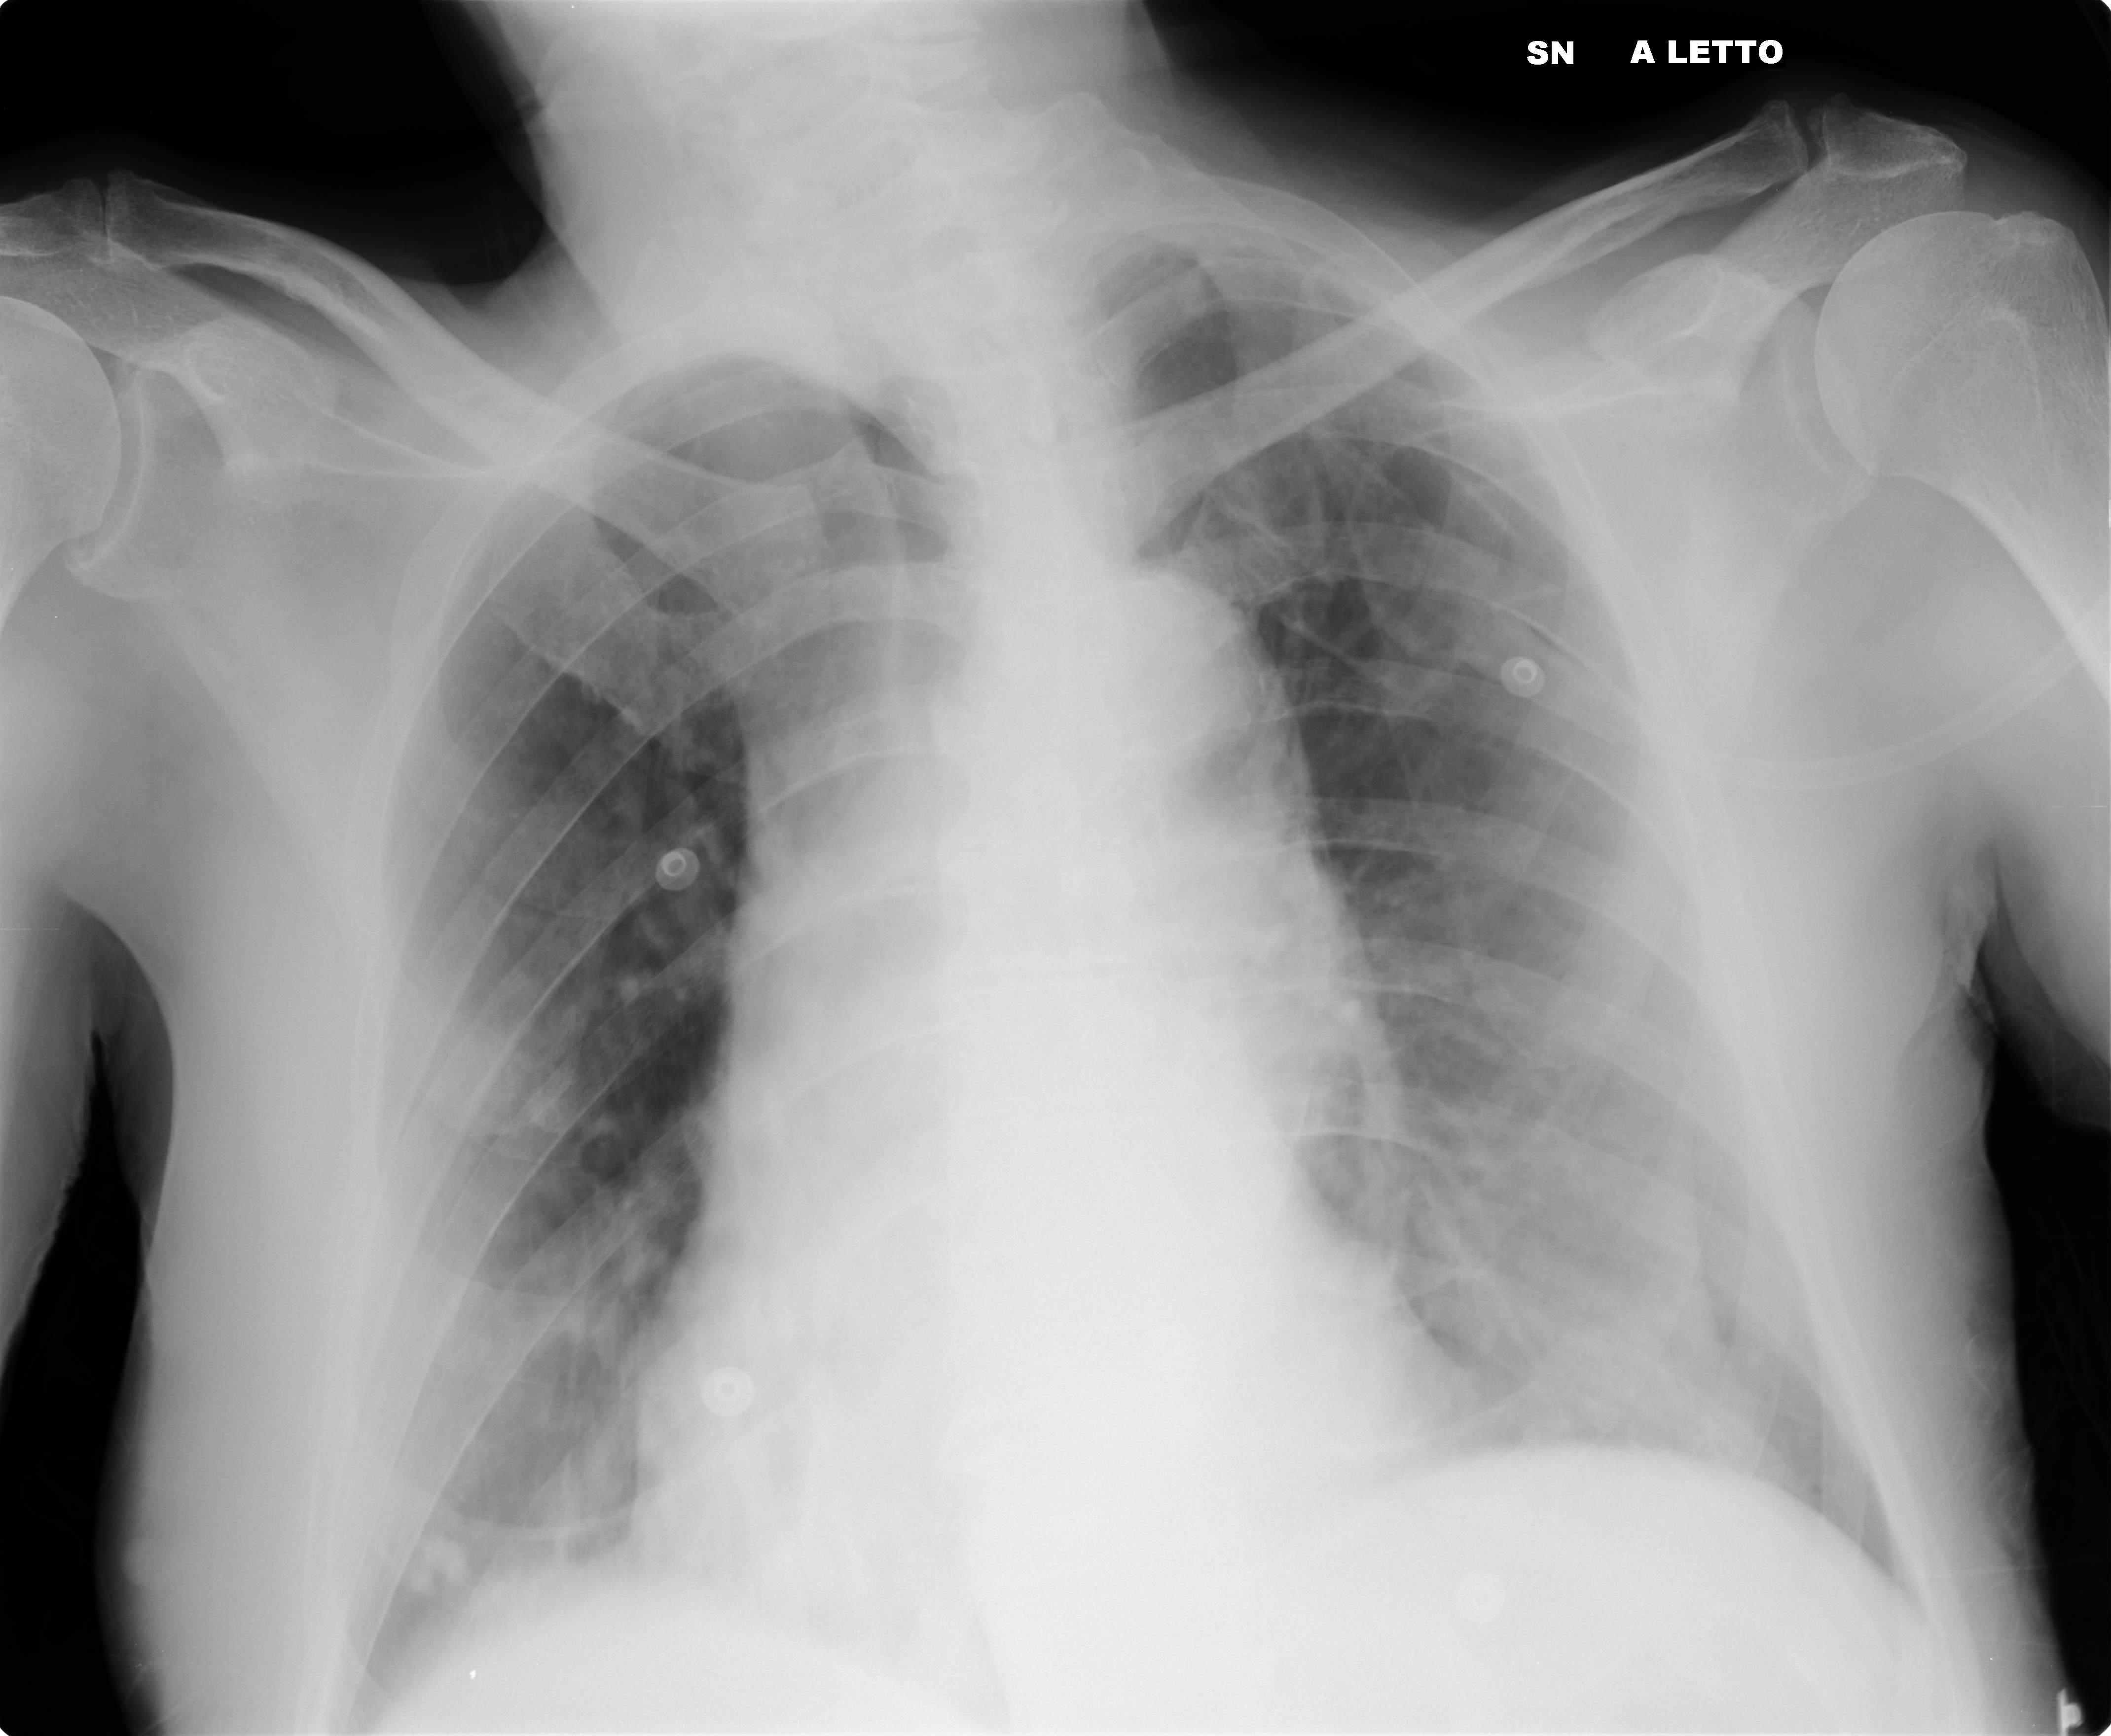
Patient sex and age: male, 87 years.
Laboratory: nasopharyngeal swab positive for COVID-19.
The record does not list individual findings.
Chest X-ray (CXR).
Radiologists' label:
Abnormal finding present.